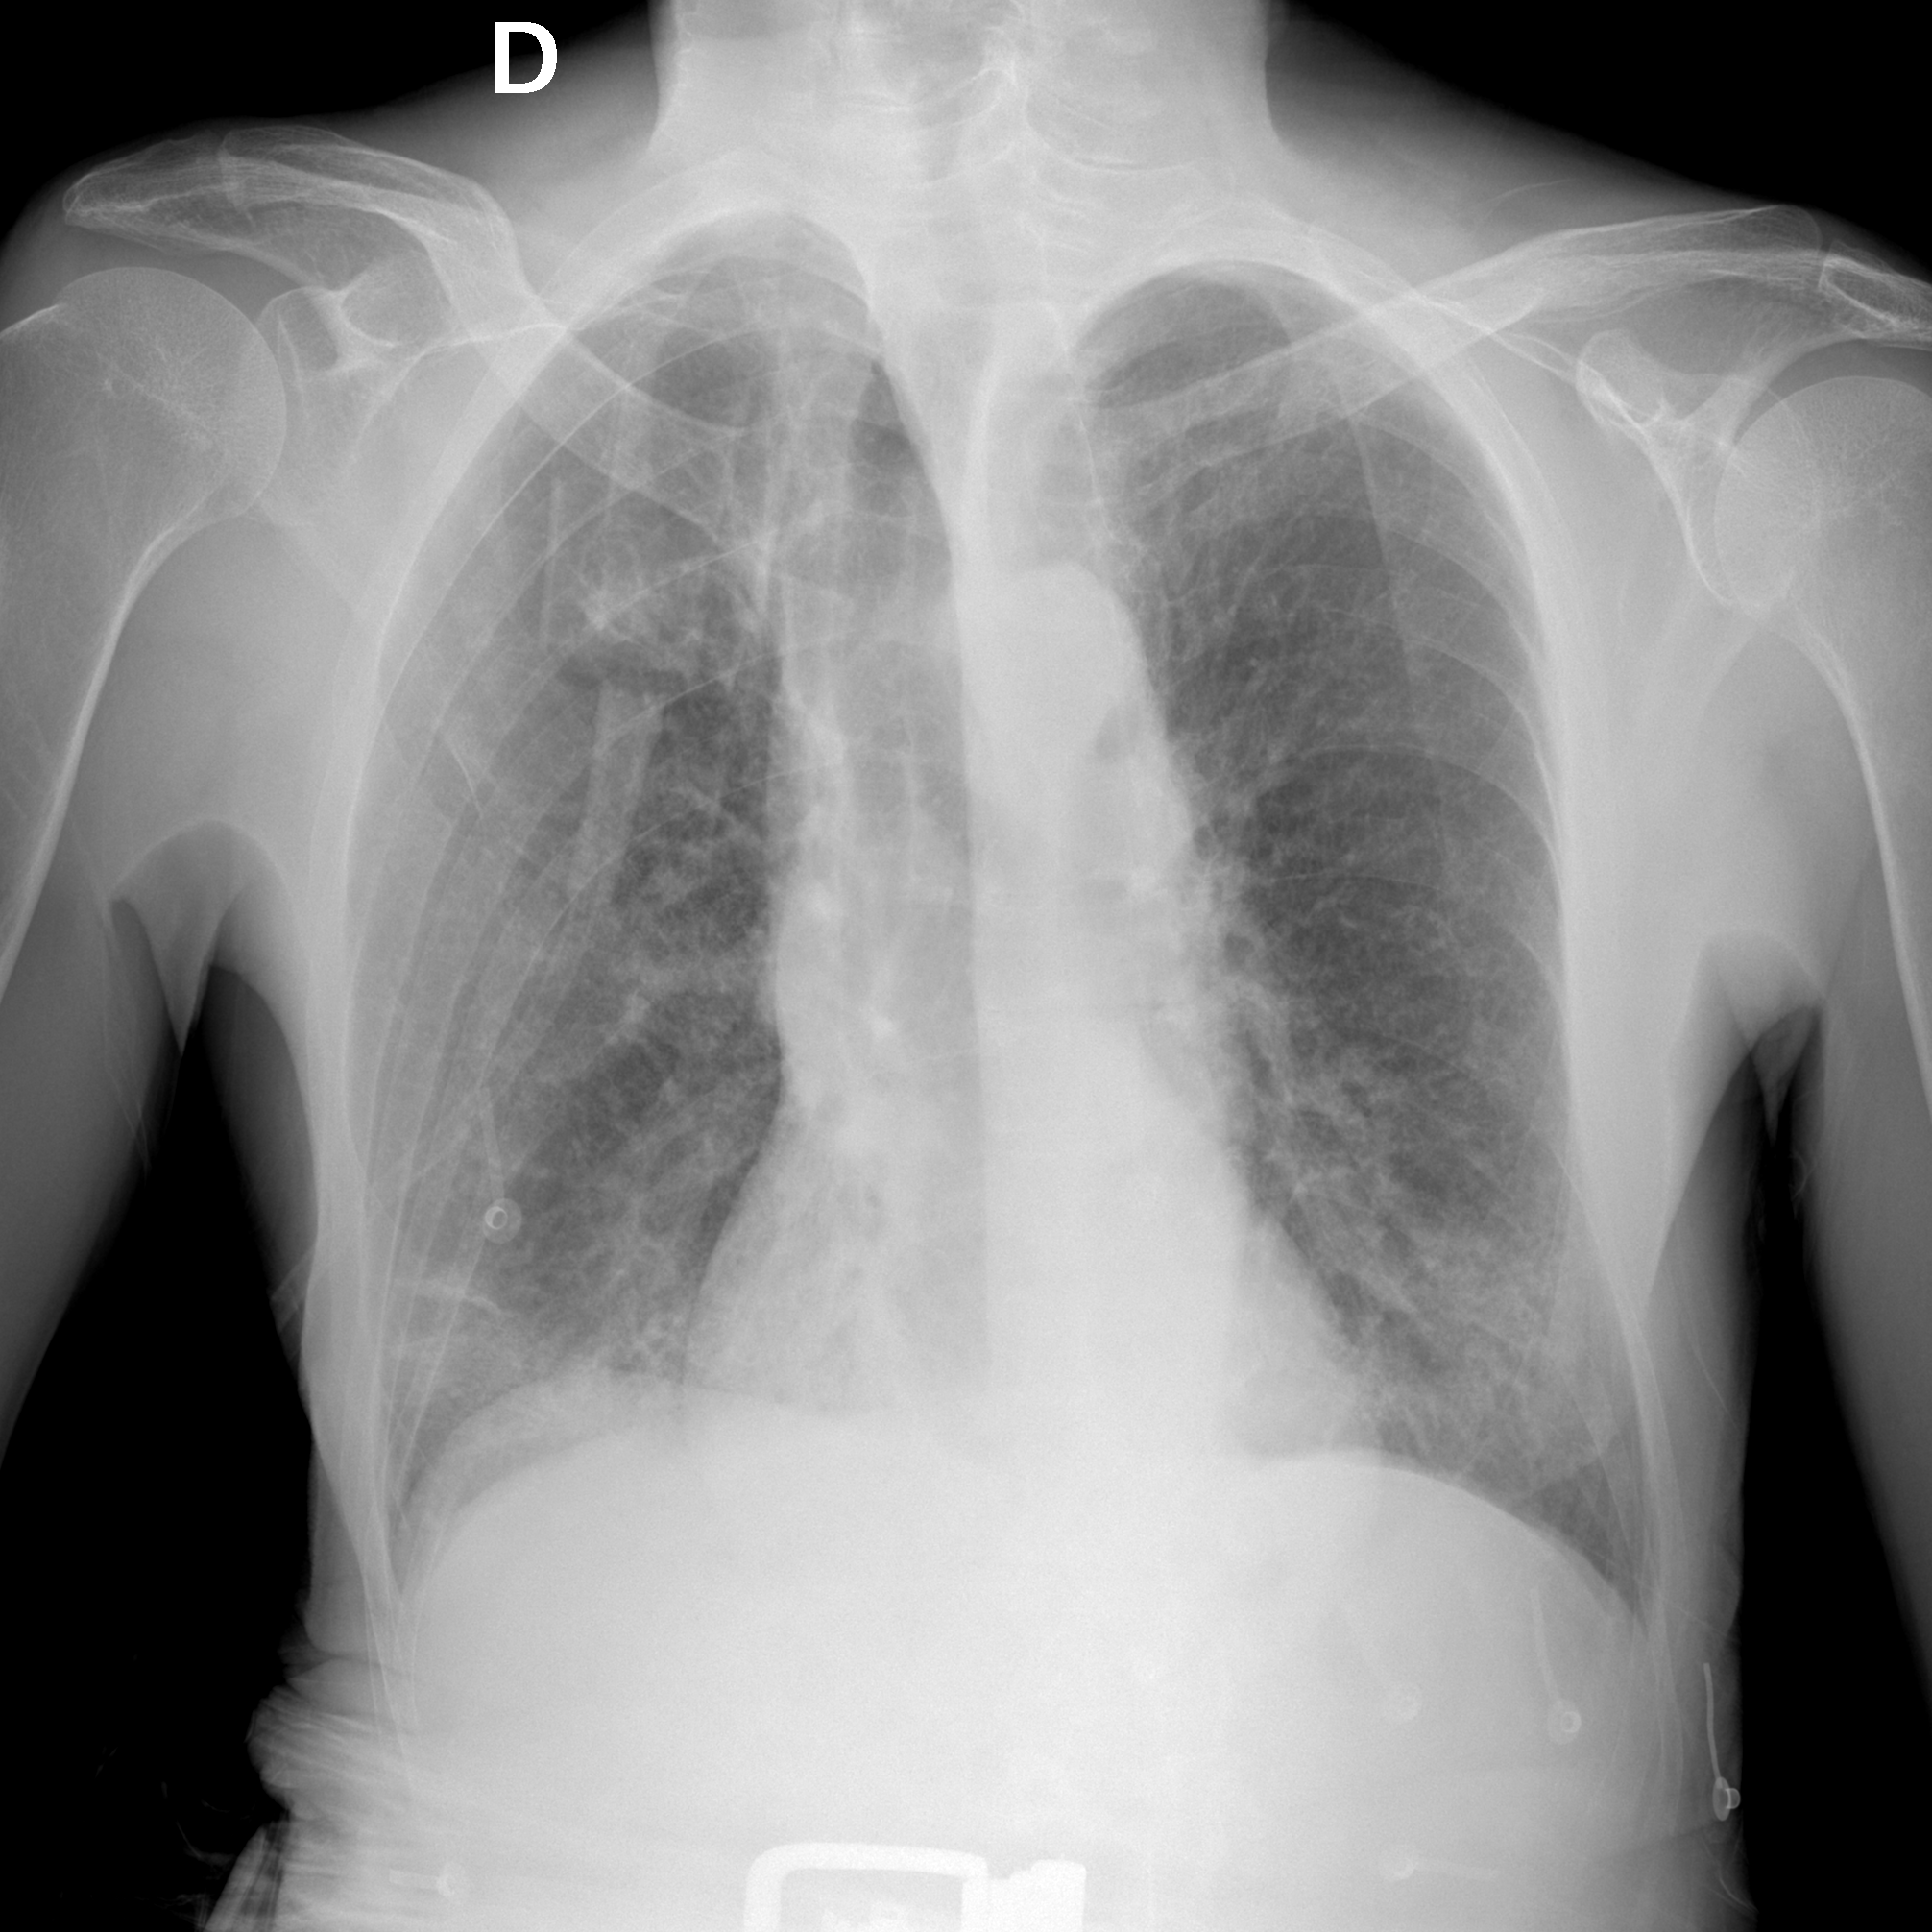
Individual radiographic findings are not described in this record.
Chest radiograph, AP (anteroposterior) view.
COVID-19 swab result:
Positive.